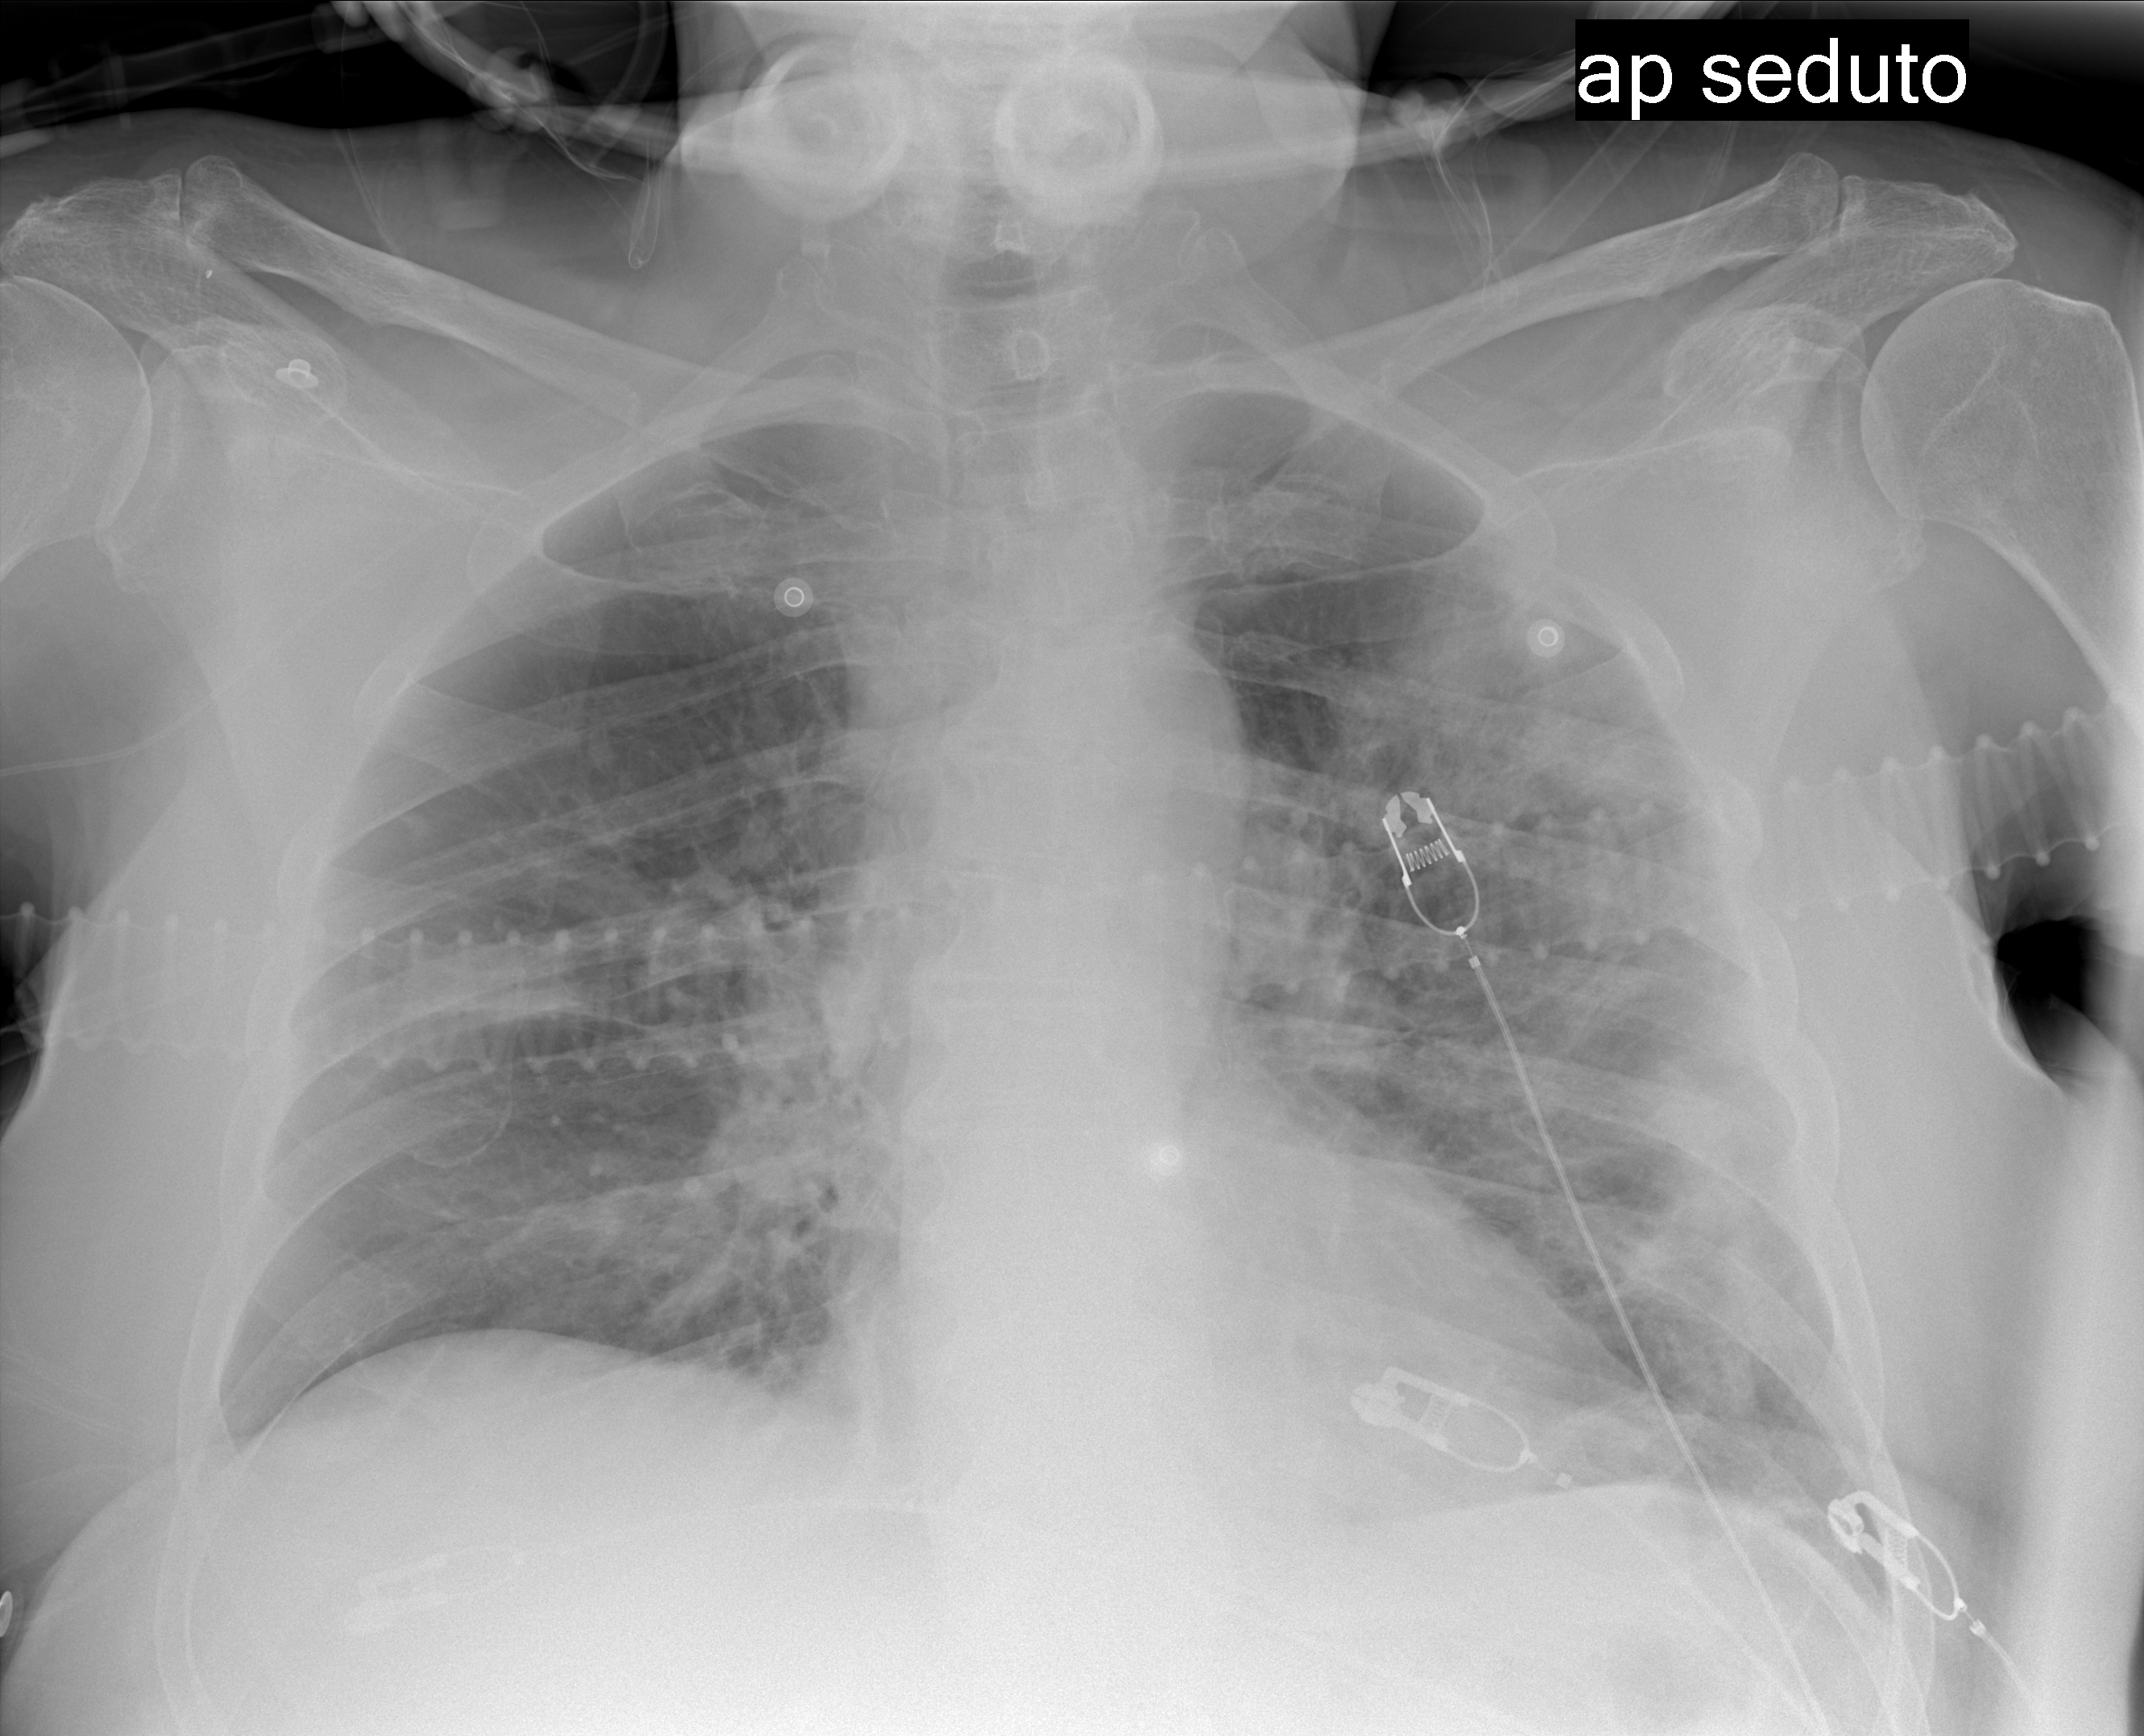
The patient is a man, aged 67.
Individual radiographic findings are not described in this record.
Chest radiograph, anteroposterior (AP) view.
Radiologists classed the examination as showing a radiological finding.
The patient tested positive for COVID-19 on a nasopharyngeal swab.